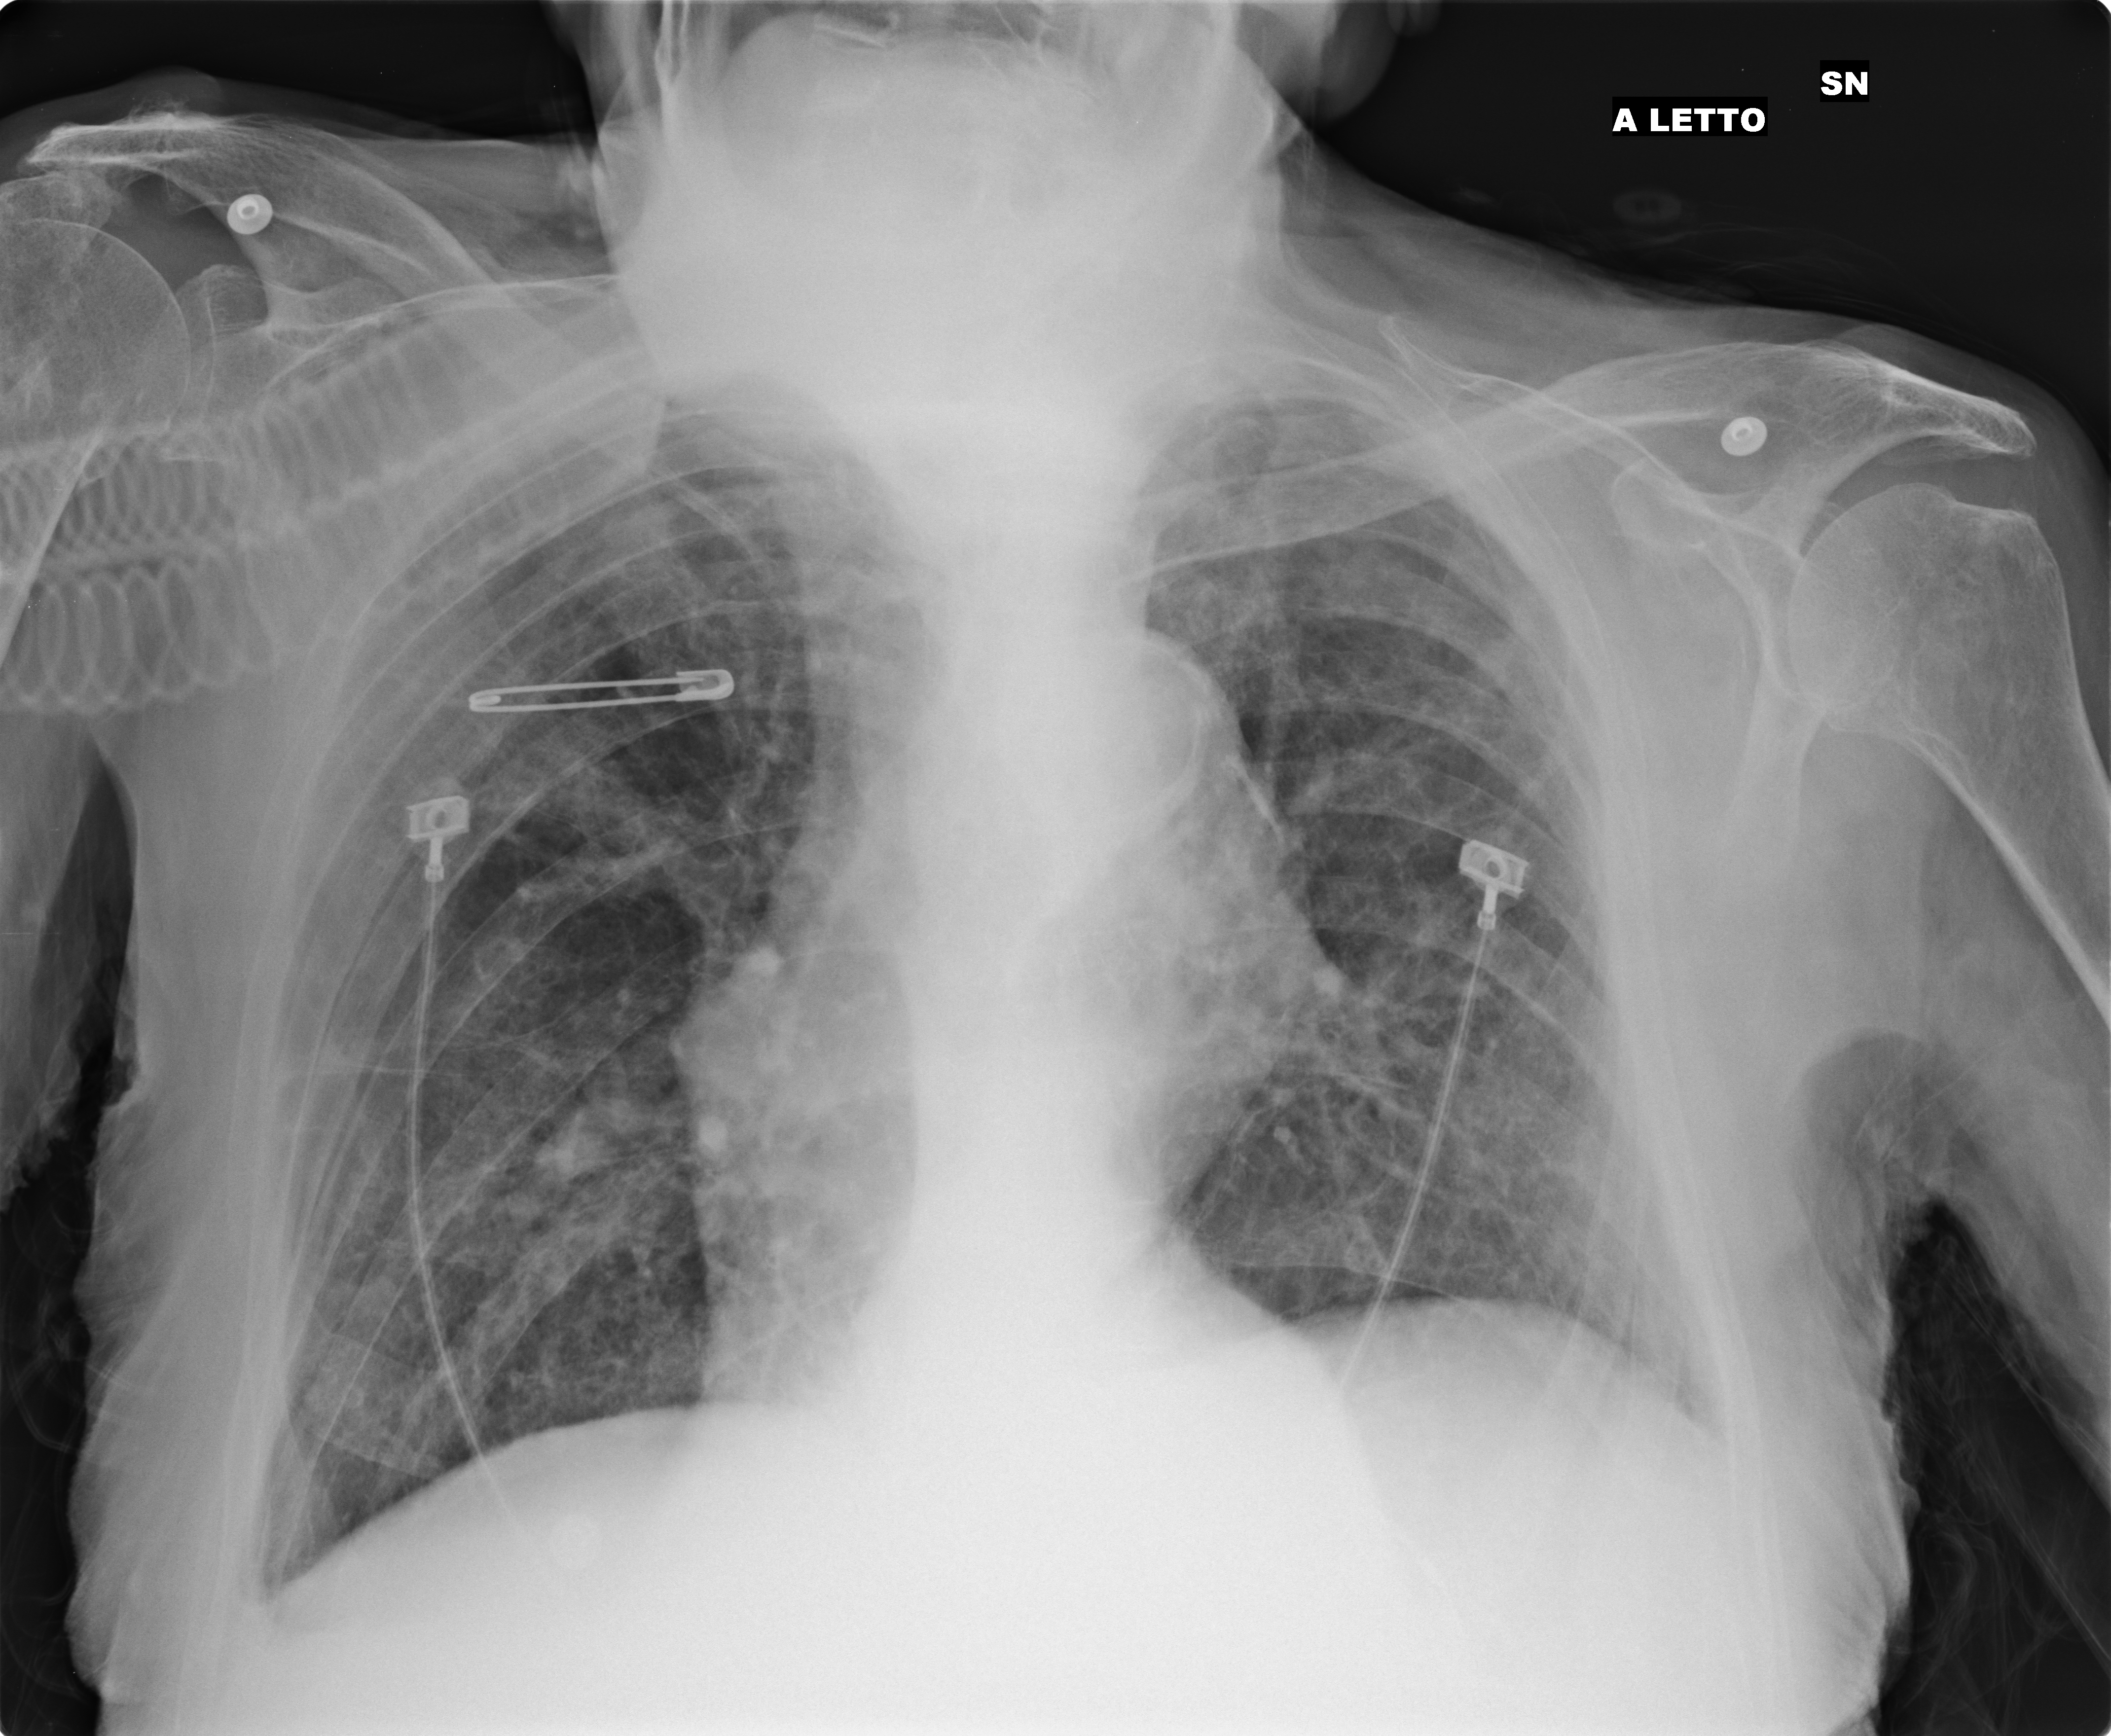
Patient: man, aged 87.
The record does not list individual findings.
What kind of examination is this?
Examination: chest radiograph.
The patient's COVID-19 swab test came back negative.
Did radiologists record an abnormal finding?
No. On radiologist review, no apparent lung pathology was seen.